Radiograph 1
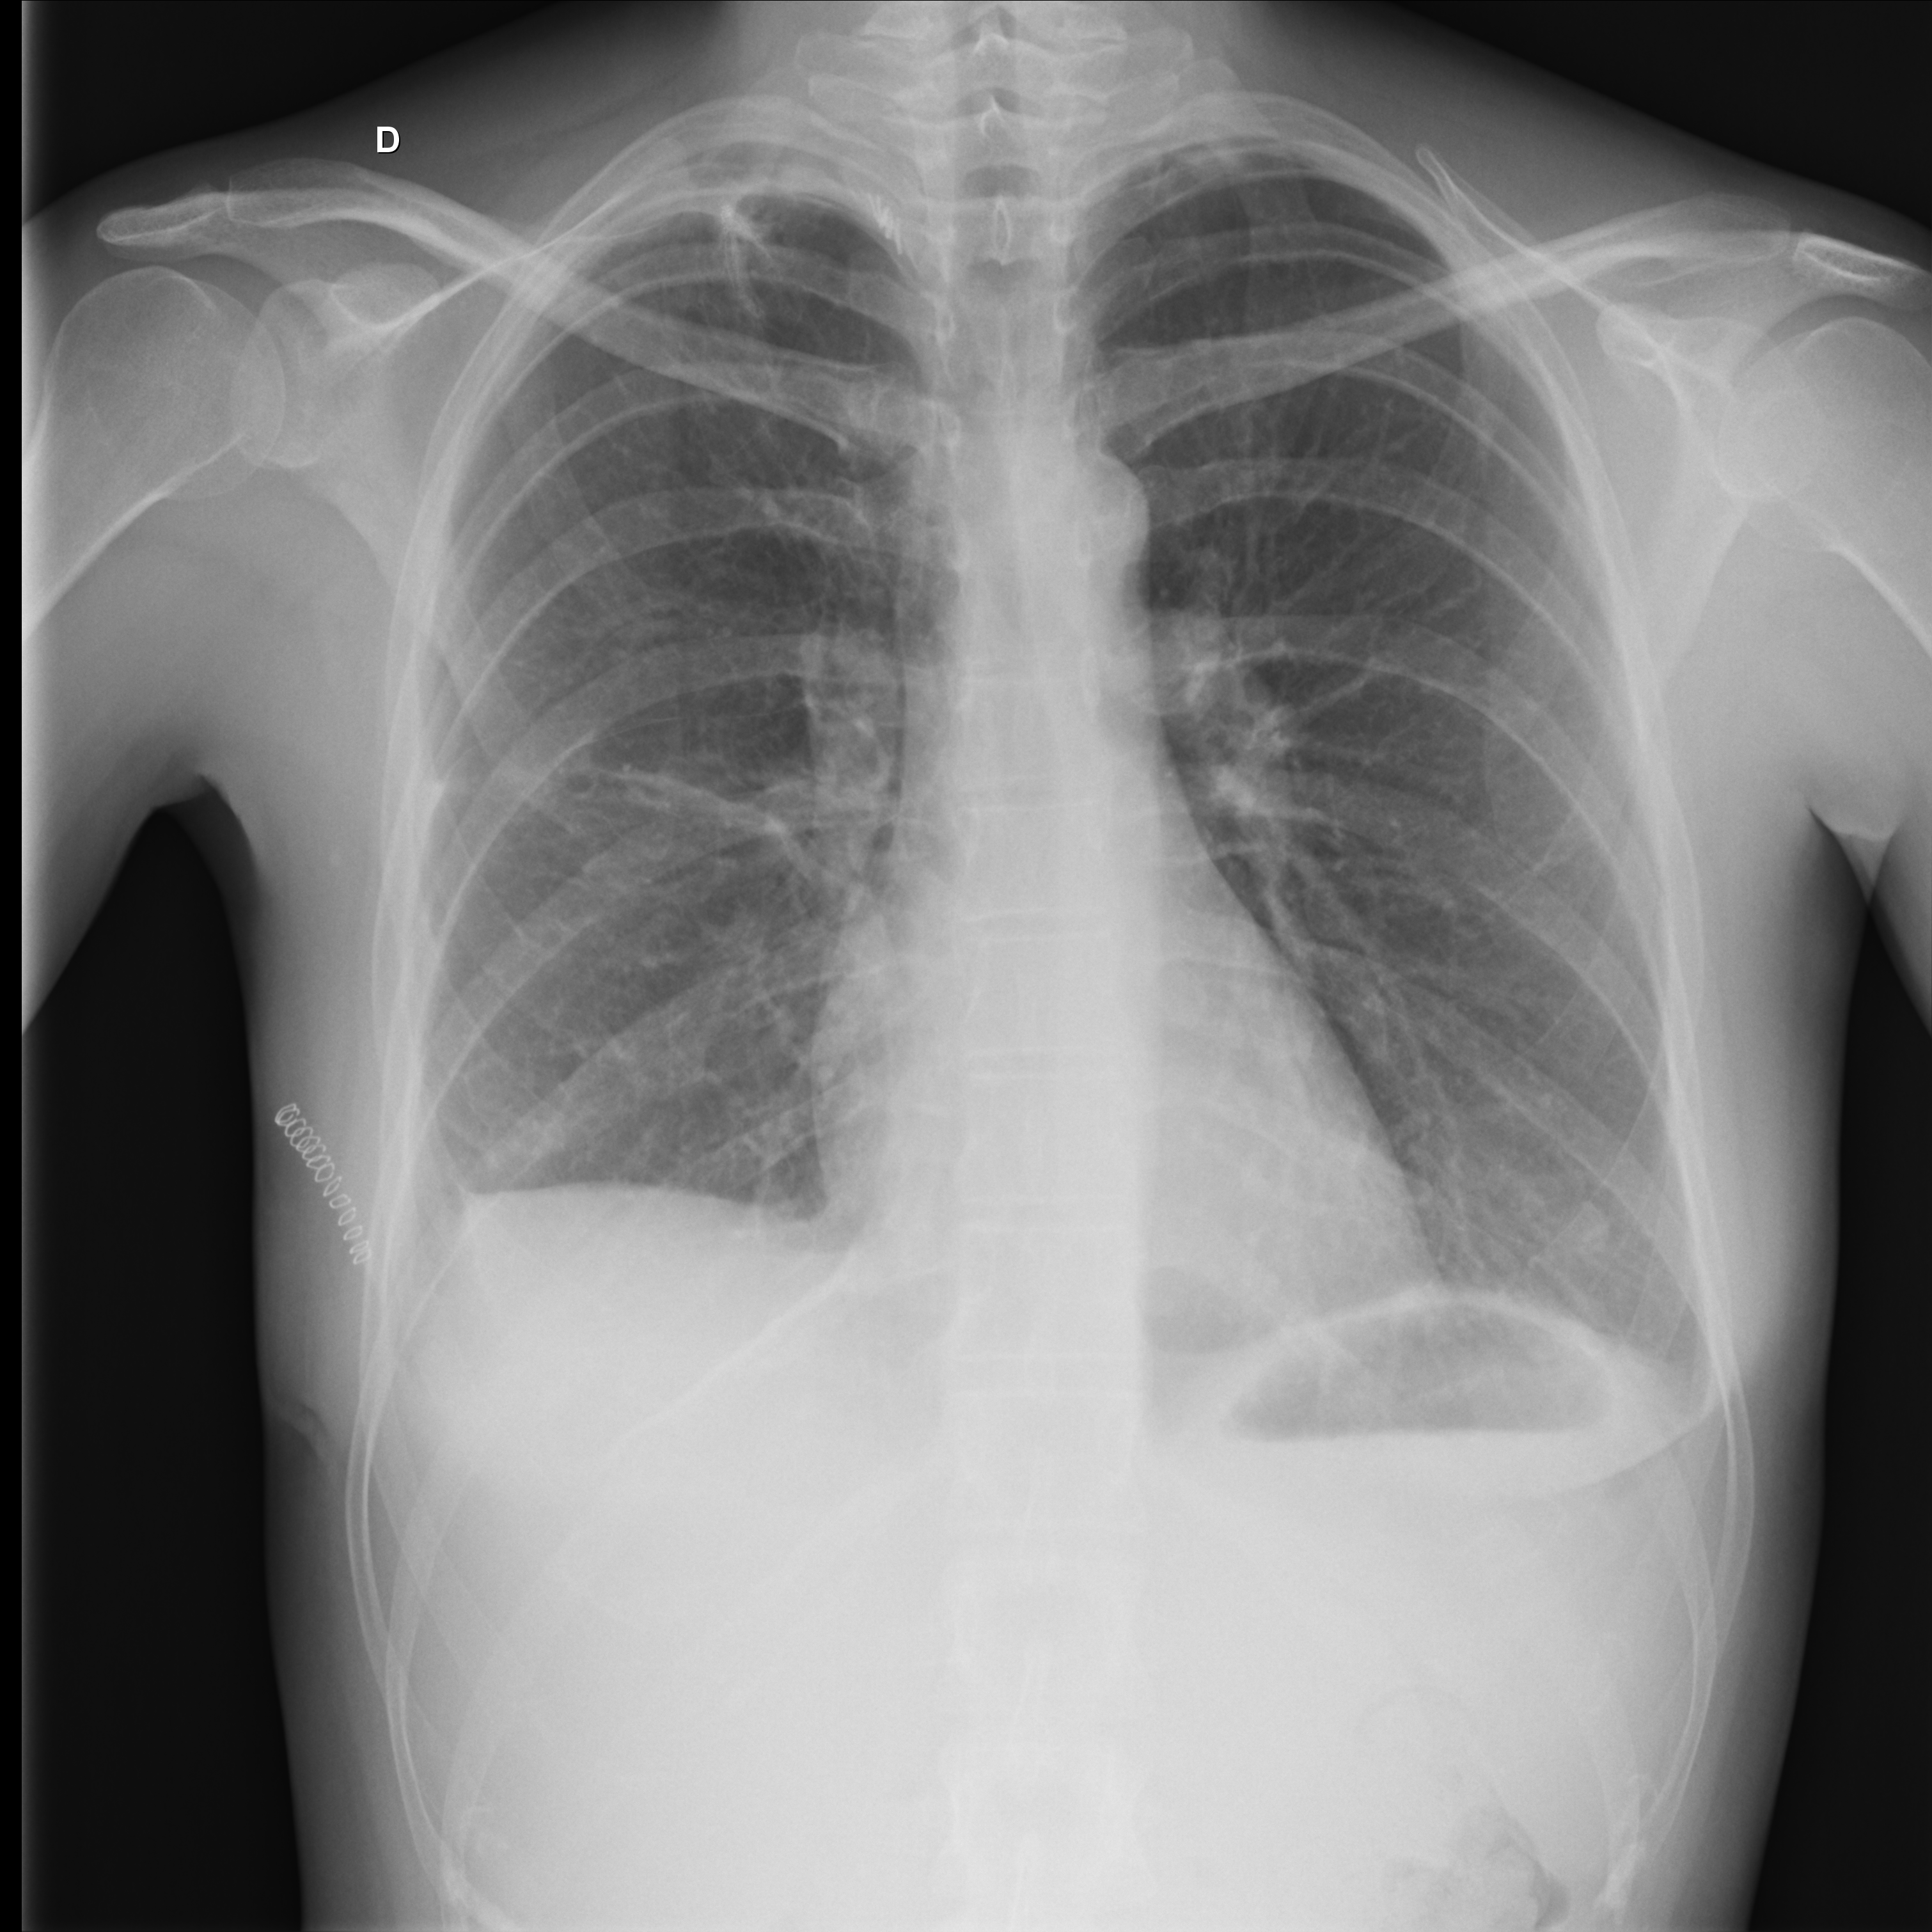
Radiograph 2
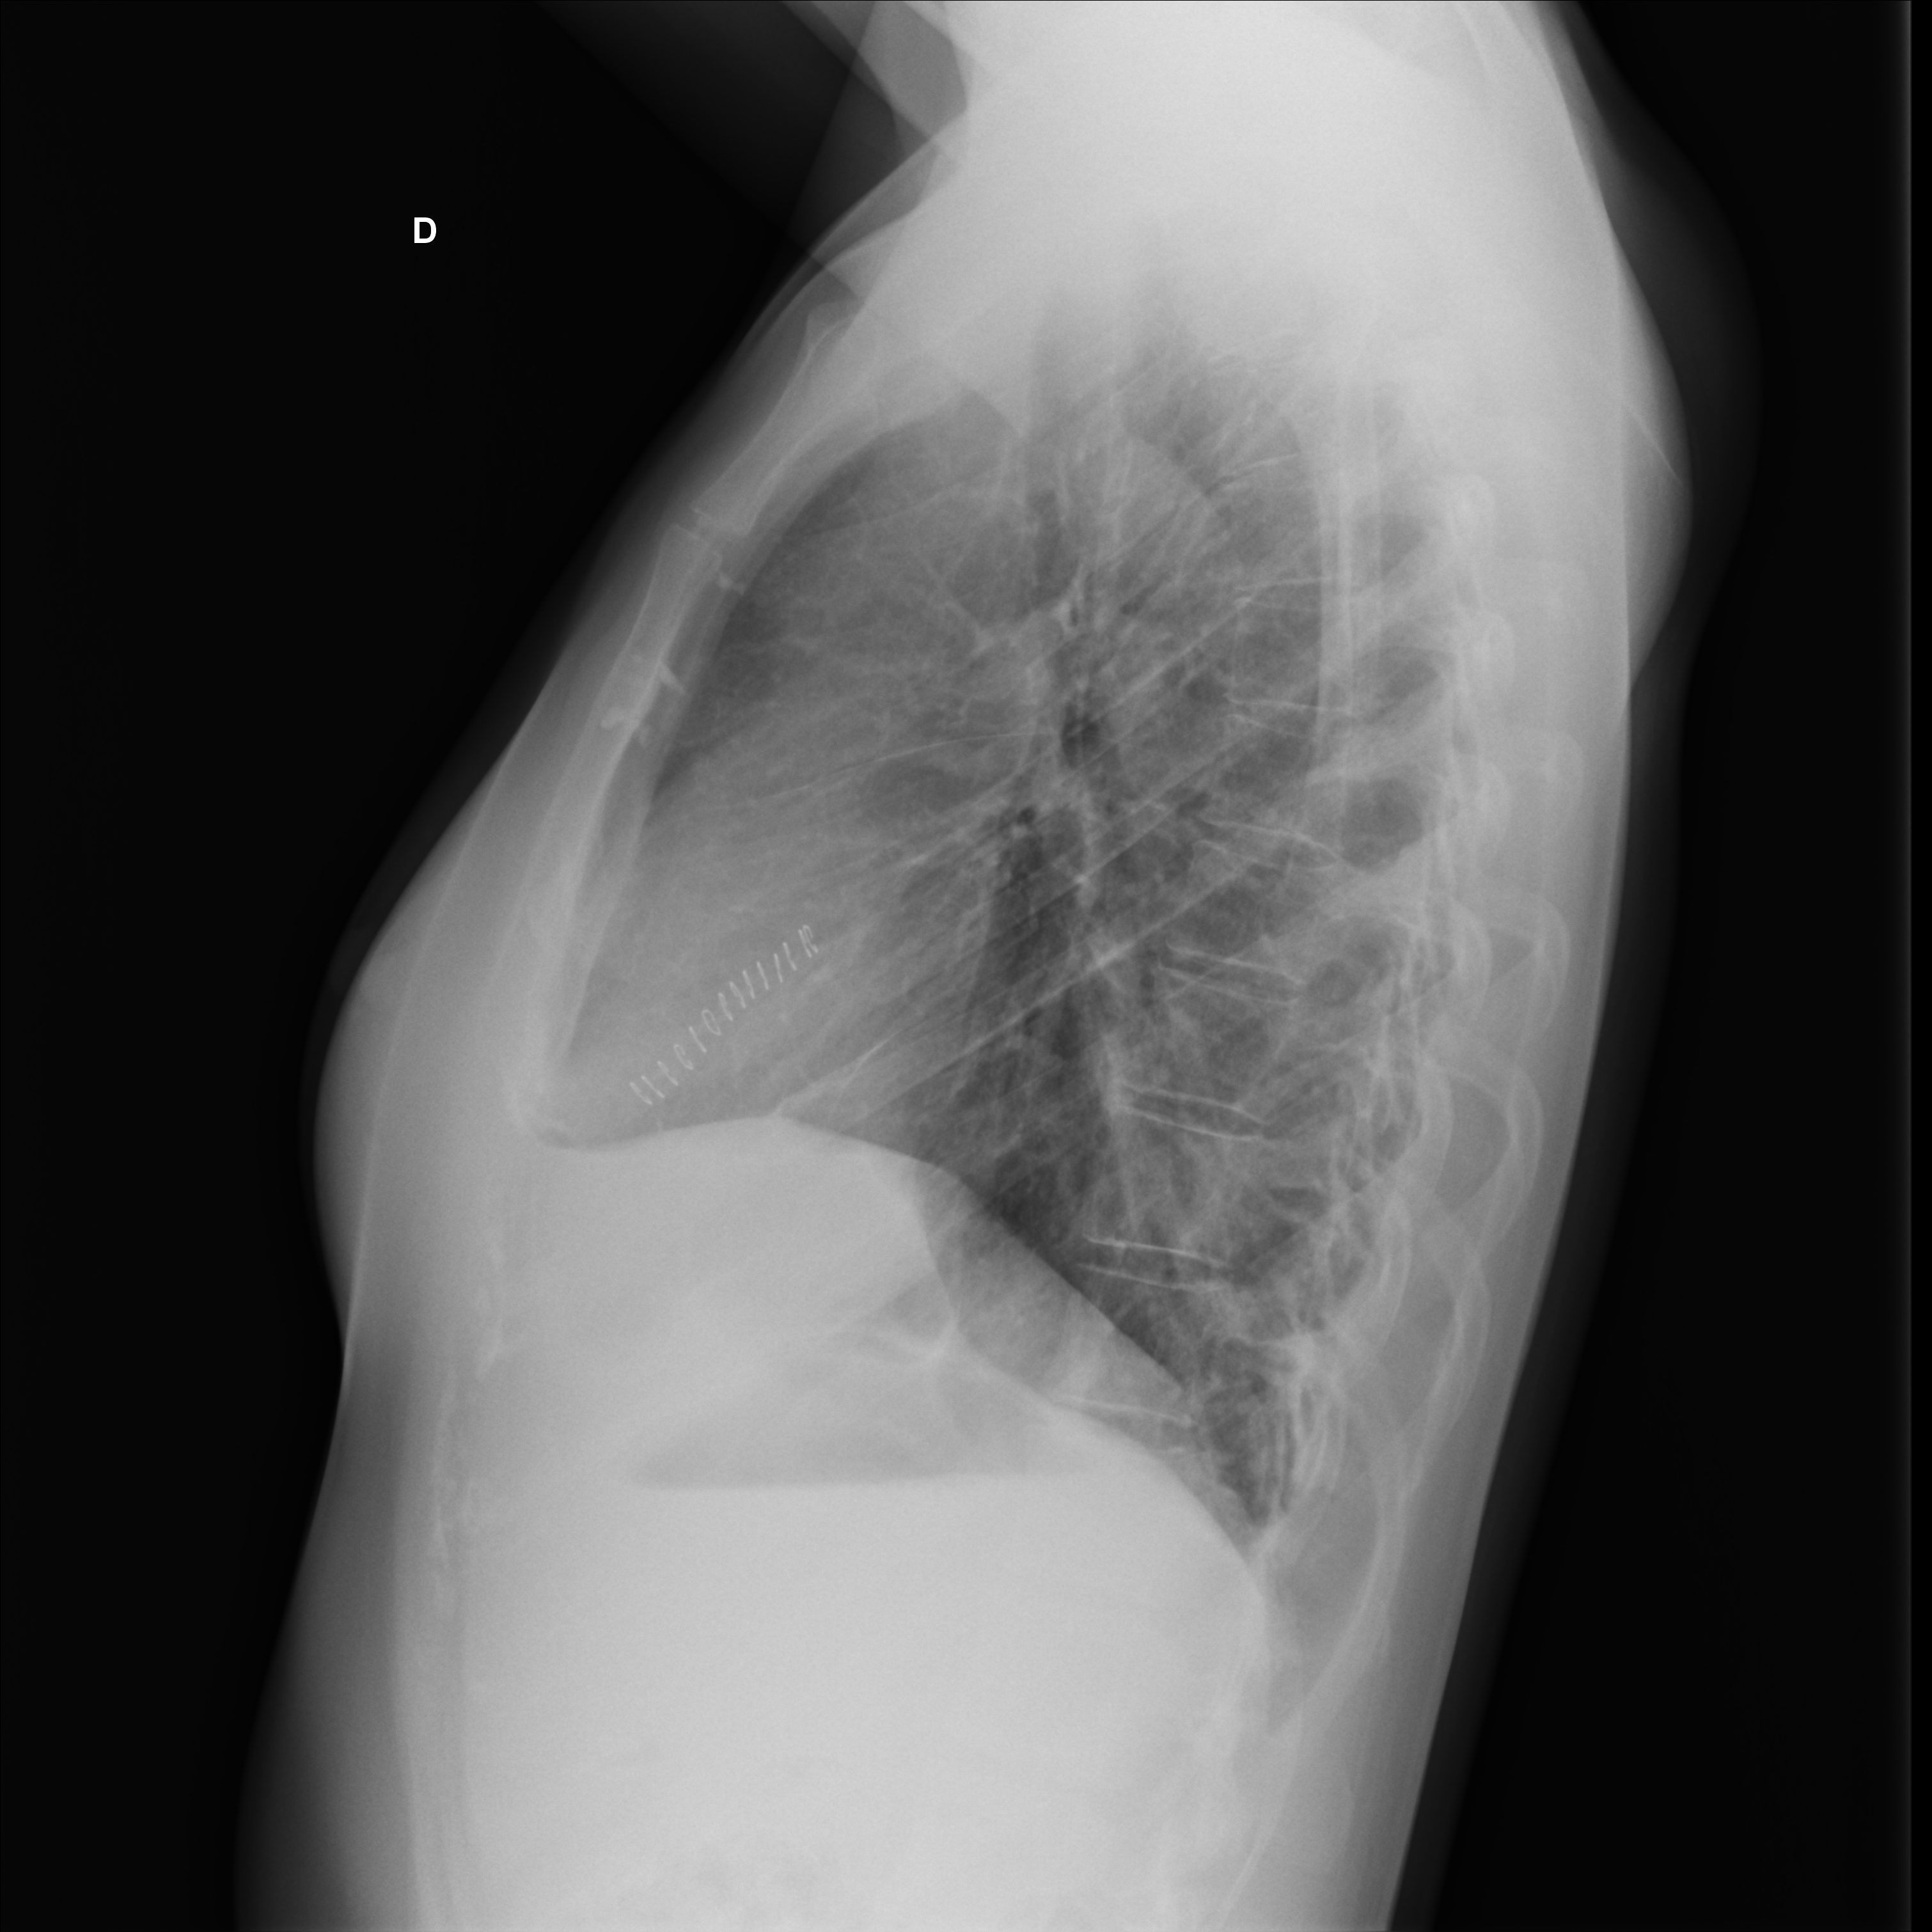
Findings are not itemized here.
Examination: CXR
Projection: PA (Radiograph 1), lateral (Radiograph 2)
COVID-19 swab: negative (virus not detected)
Recorded assessment: radiological finding recorded